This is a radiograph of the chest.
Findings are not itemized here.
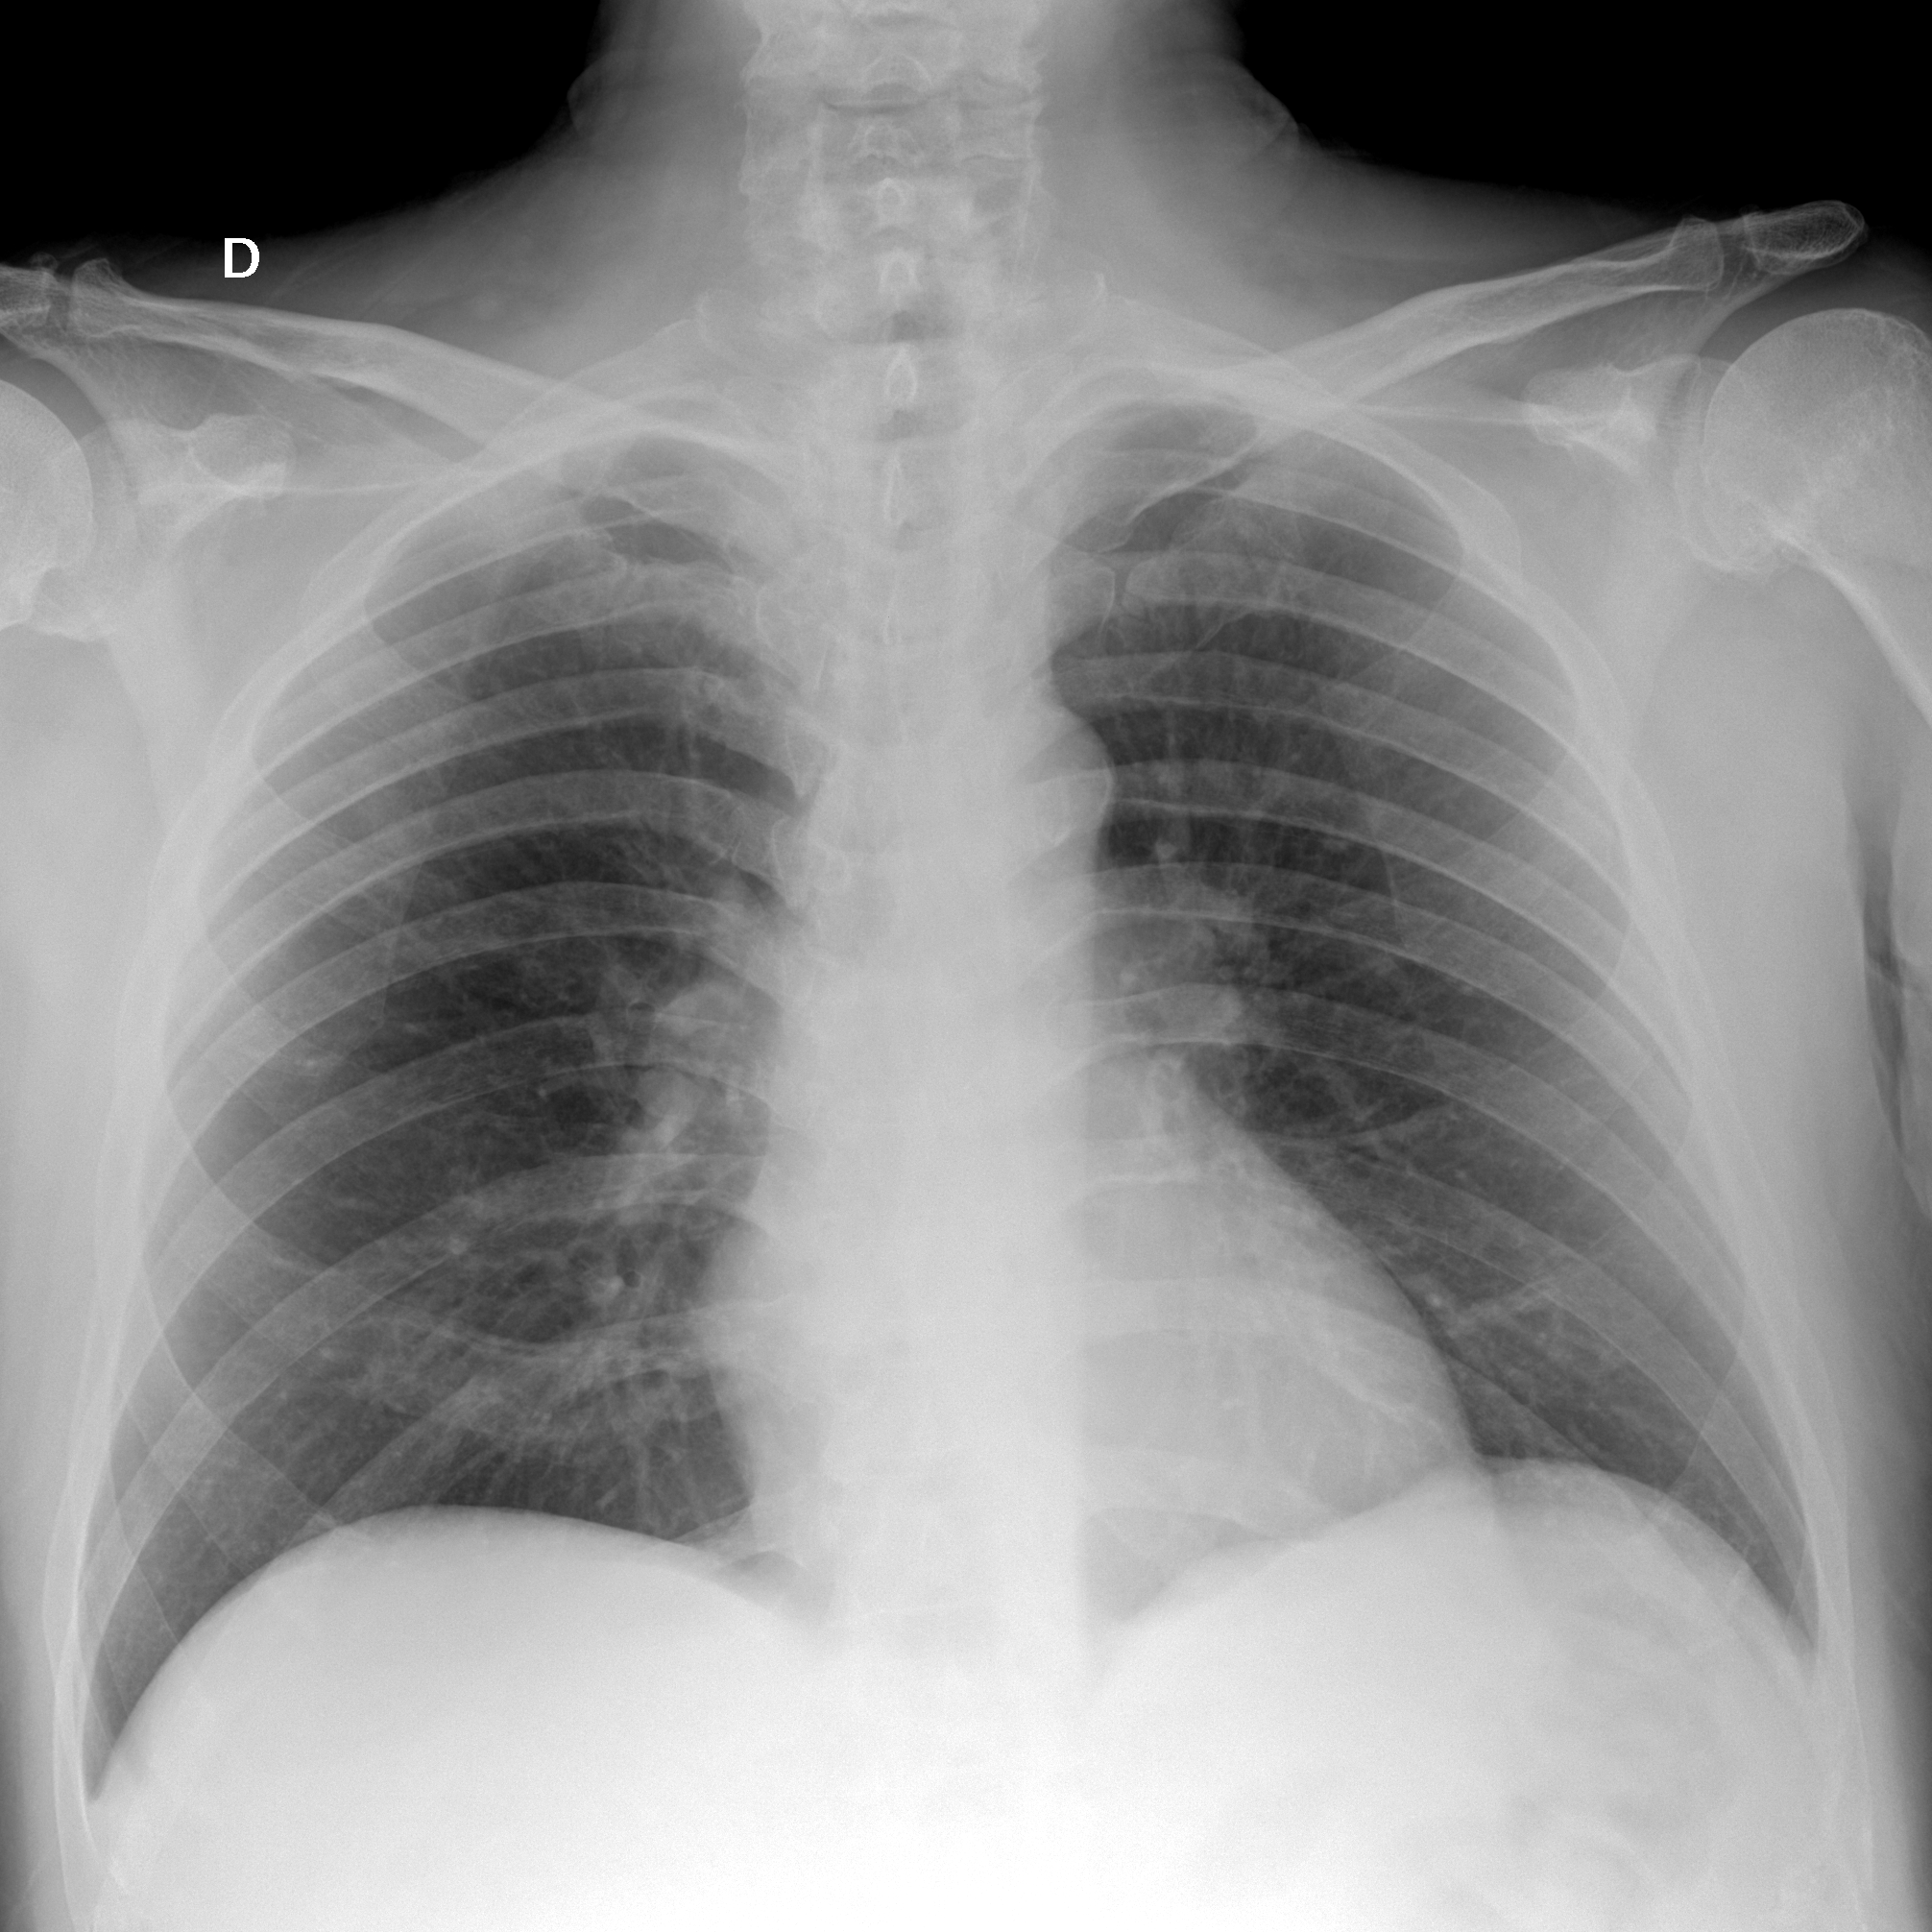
The patient tested negative for COVID-19 on a nasopharyngeal swab.
According to the record, there is no apparent lung pathology.